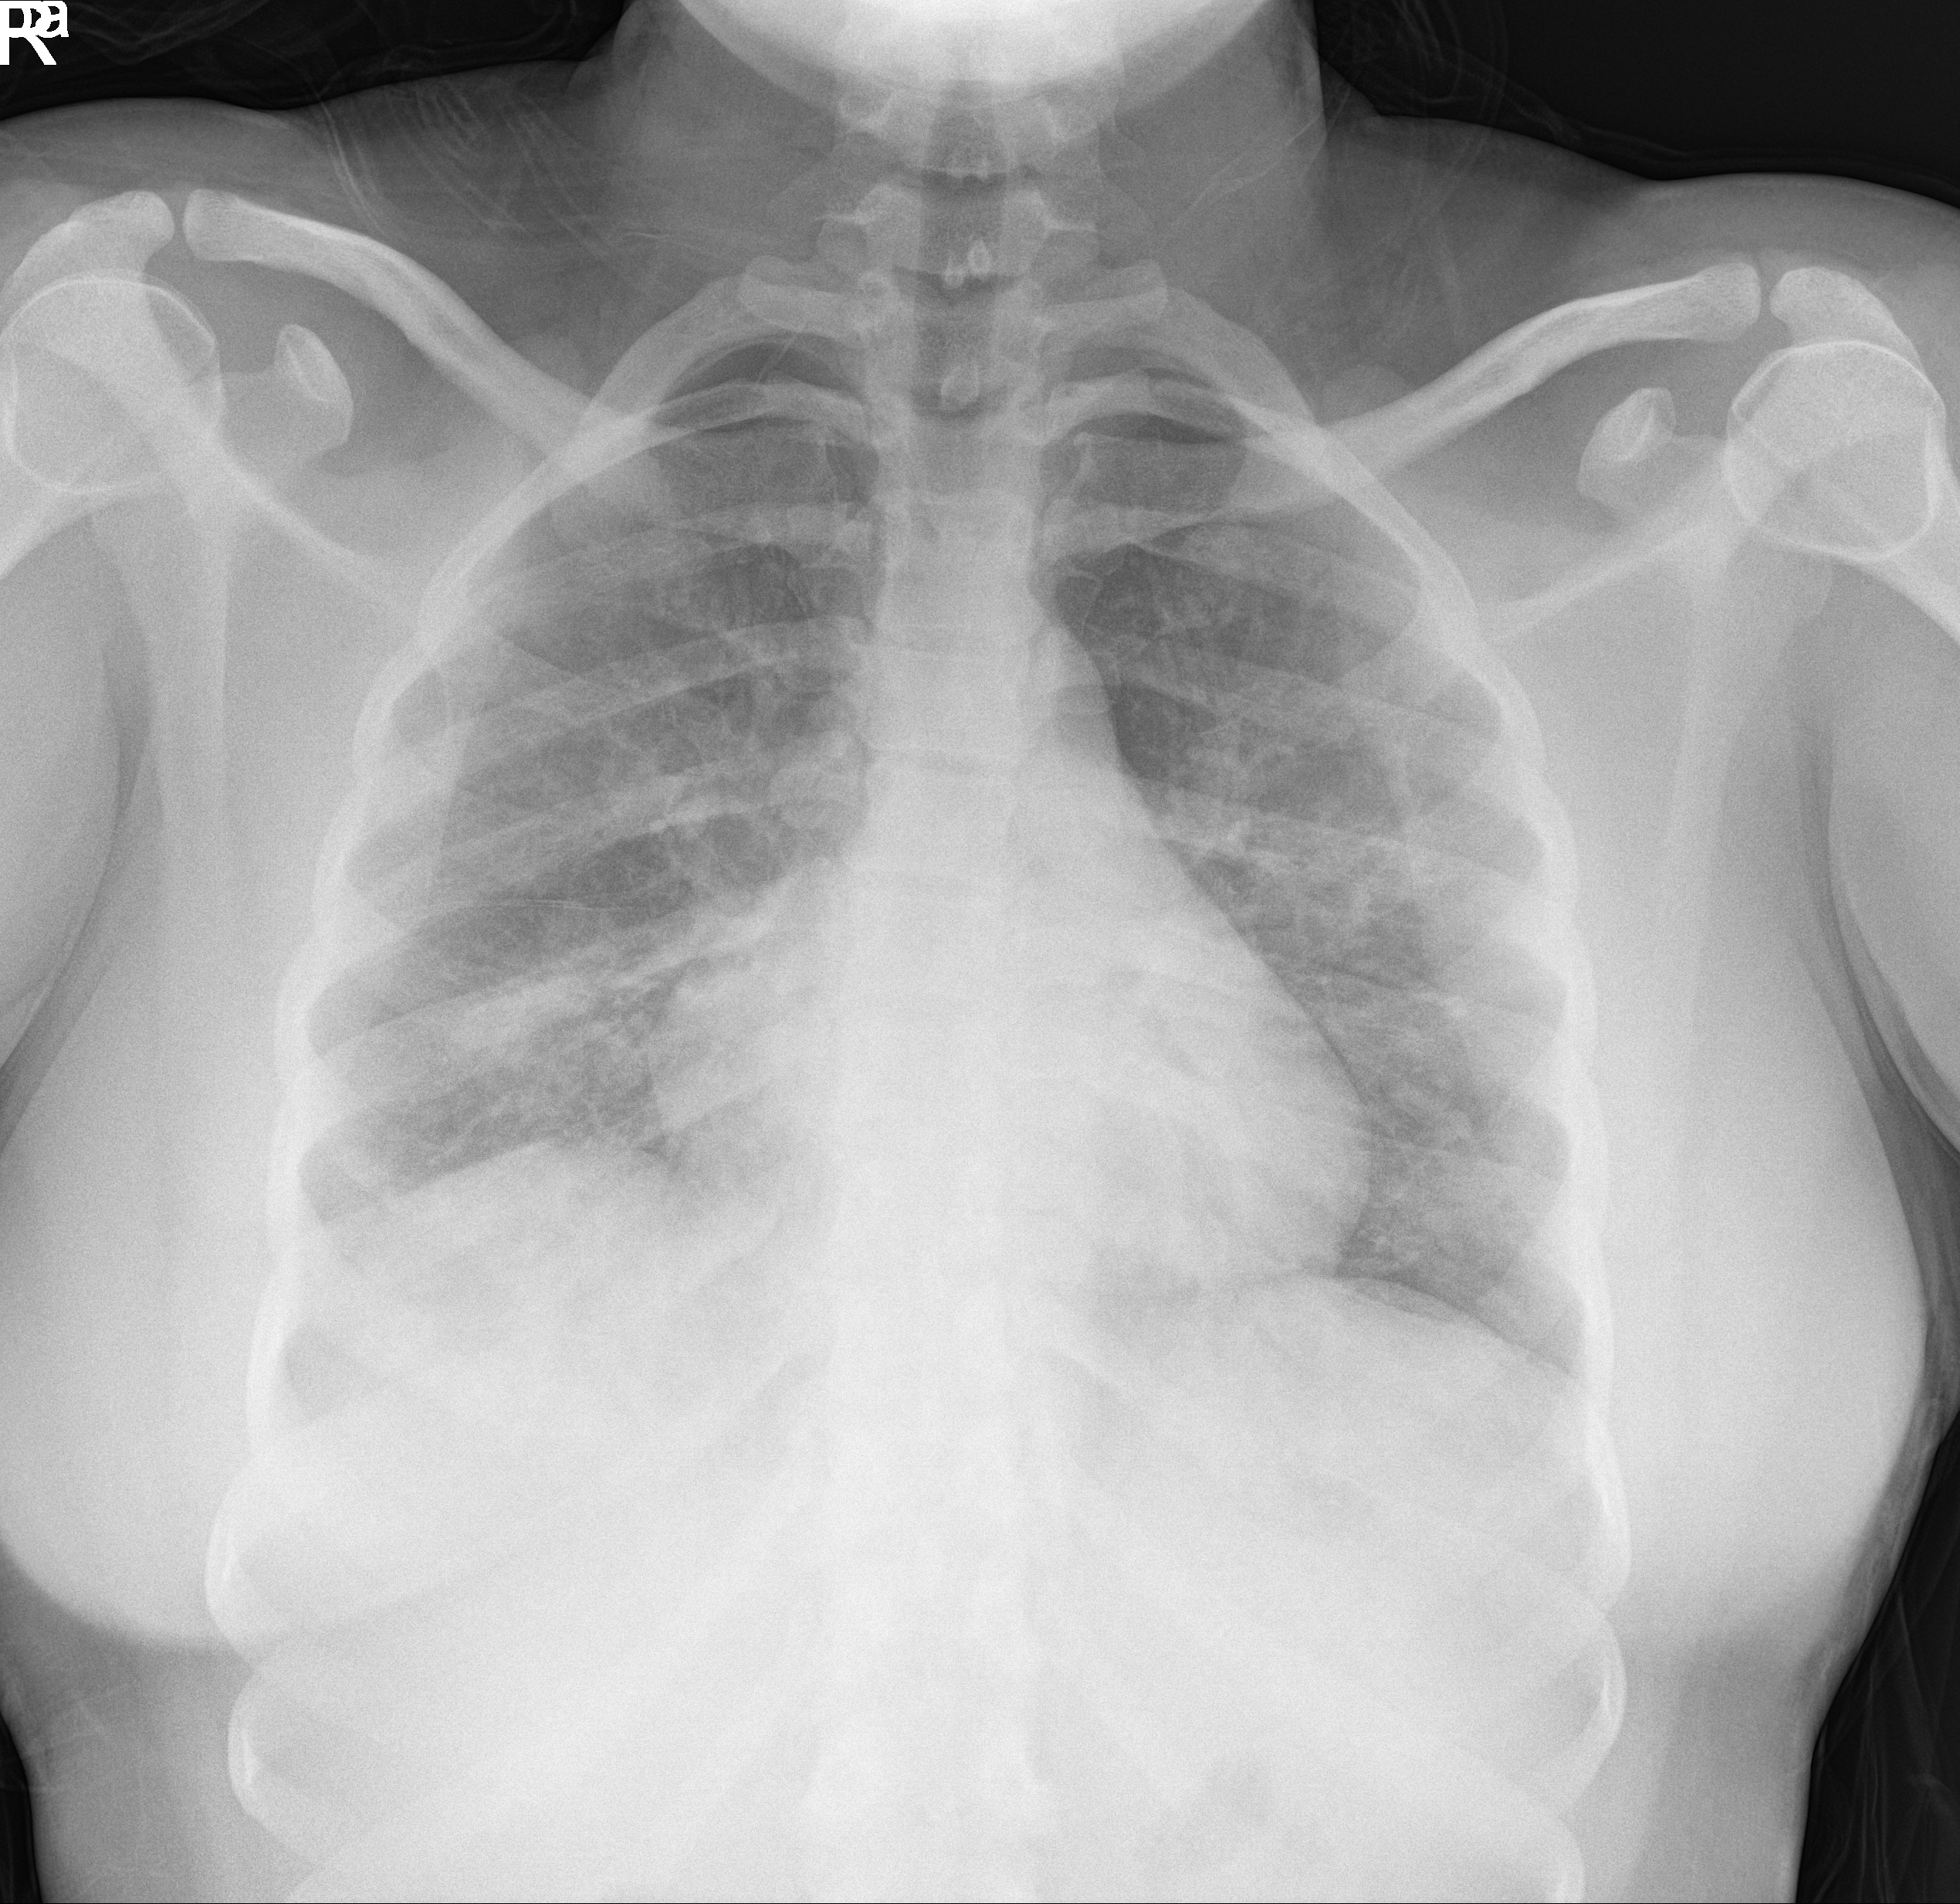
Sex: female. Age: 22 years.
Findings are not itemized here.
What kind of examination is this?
Chest X-ray, posteroanterior (PA) projection.
The patient tested positive for COVID-19 on a nasopharyngeal swab.